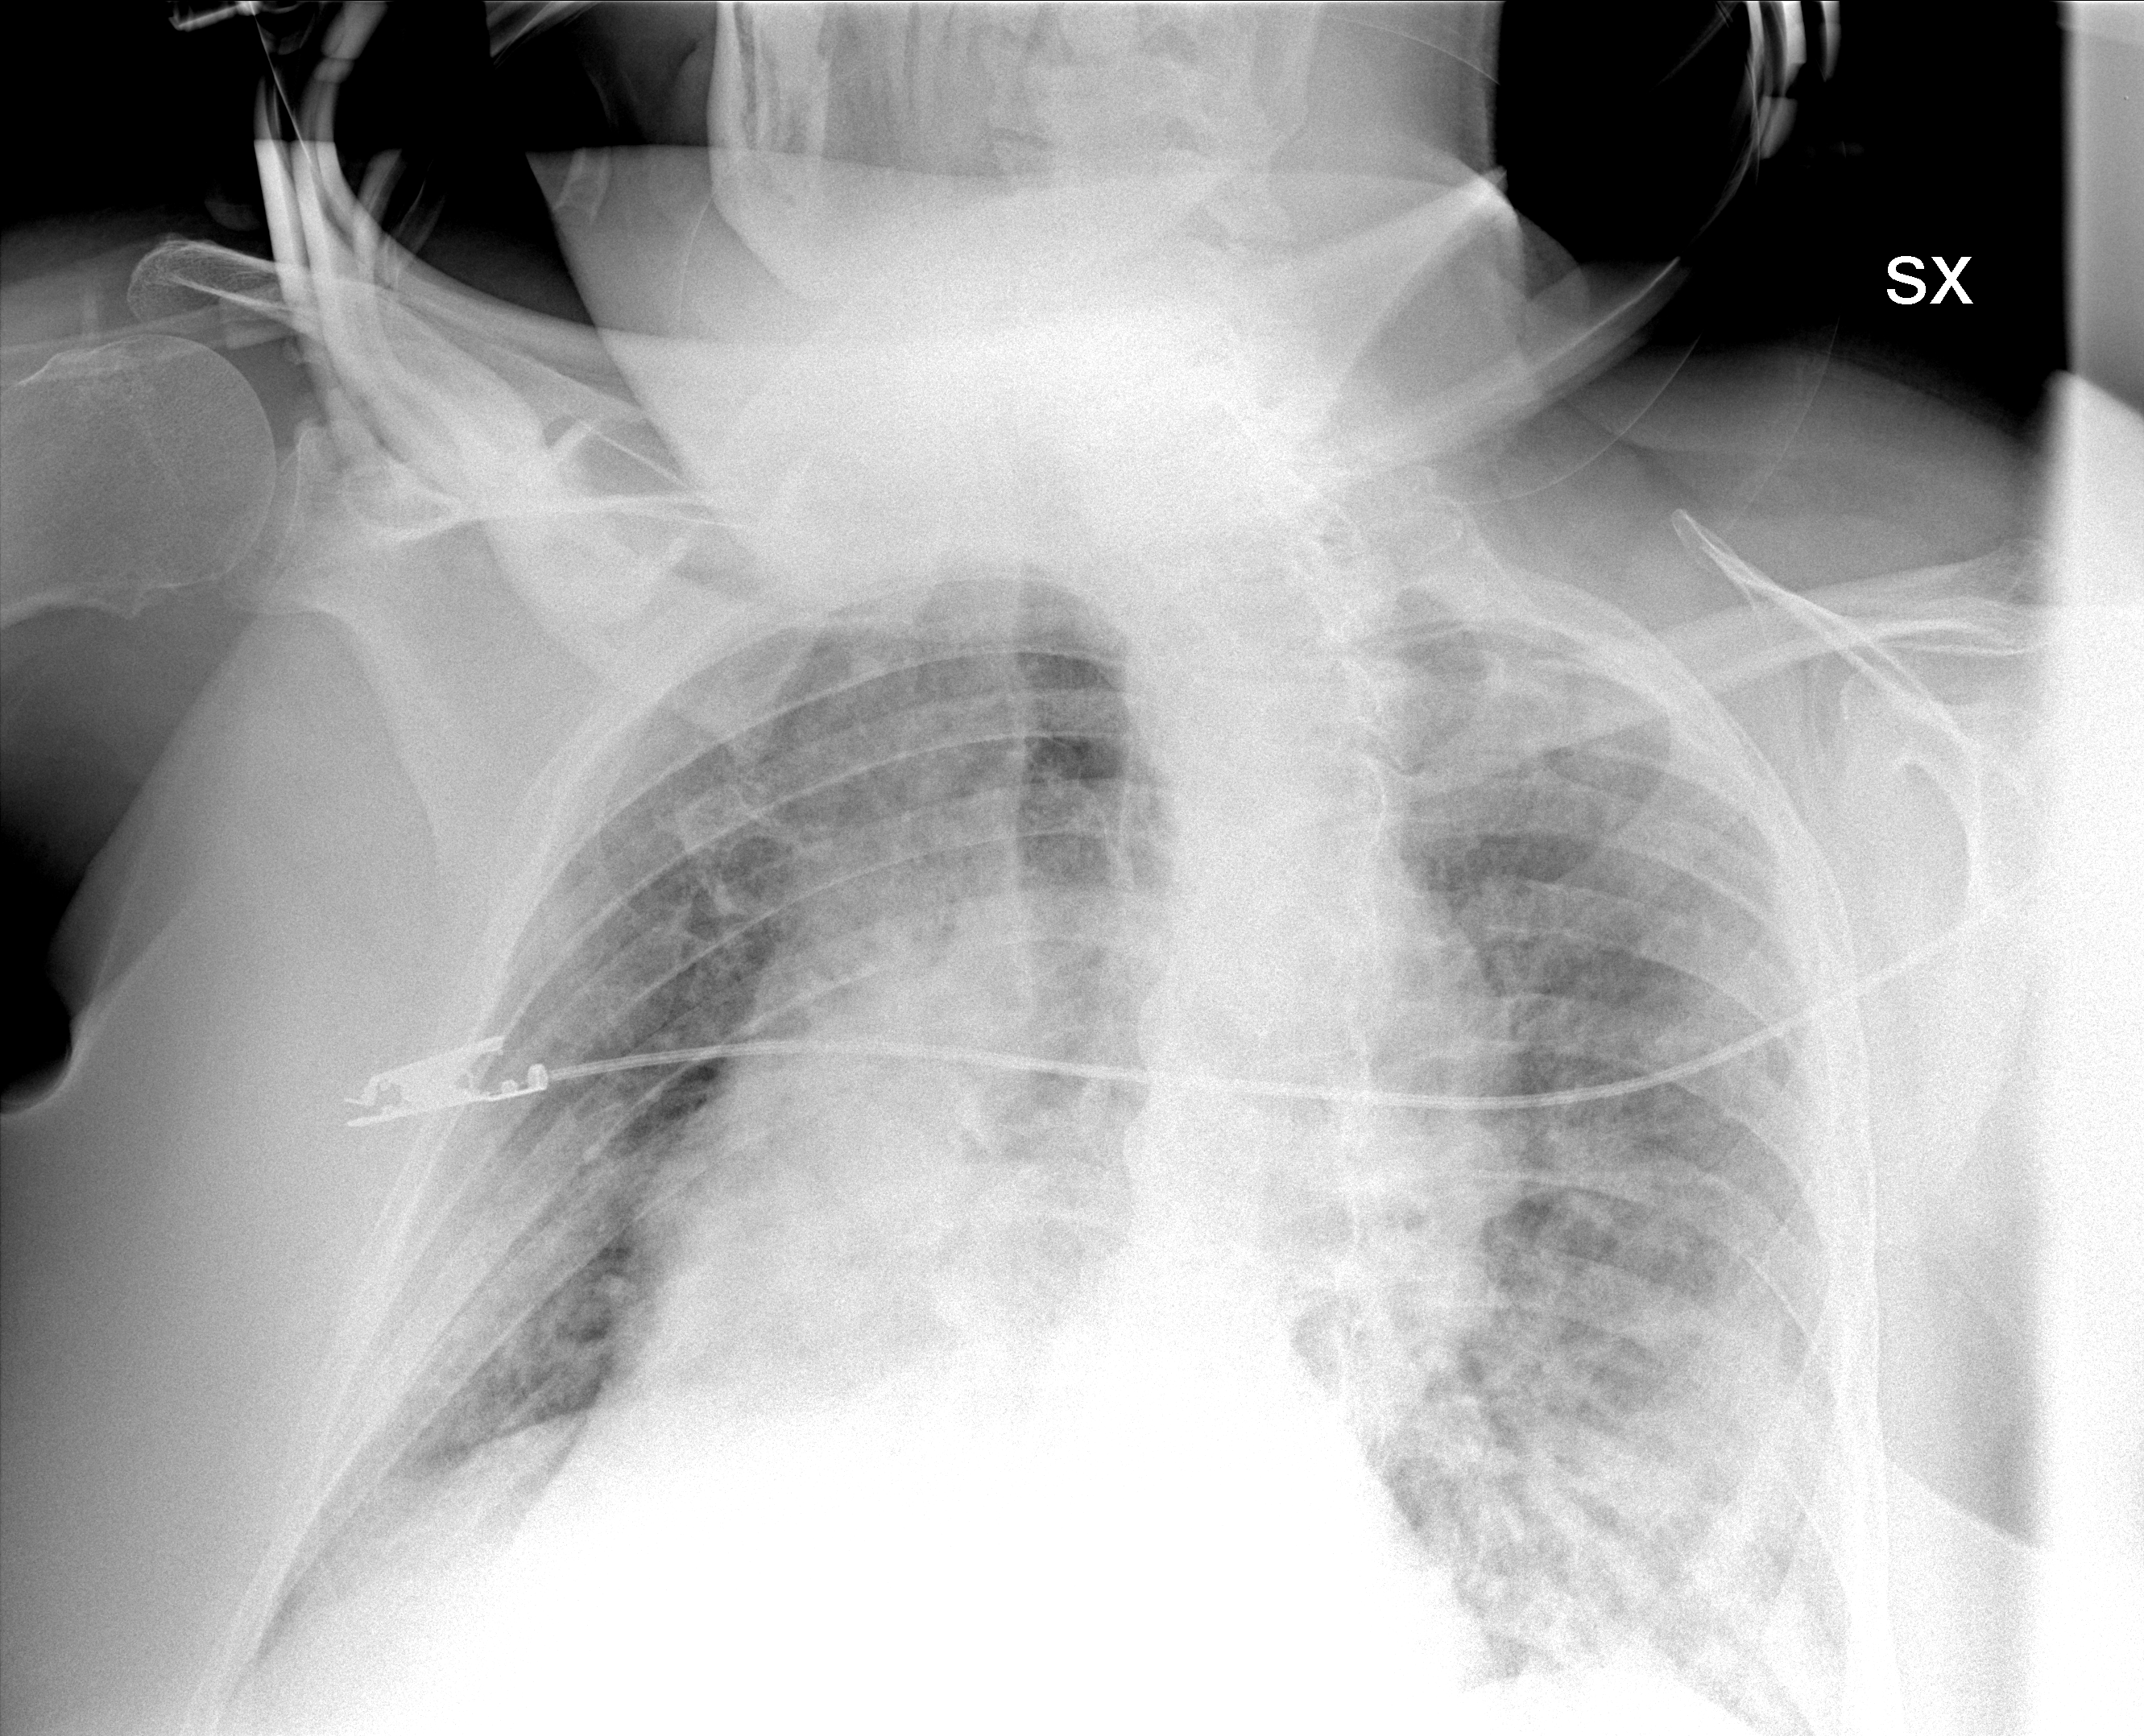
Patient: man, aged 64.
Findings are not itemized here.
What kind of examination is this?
This is a chest radiograph in the AP projection.
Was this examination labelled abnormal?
Yes. Radiologists classed the examination as showing a radiological finding.
Laboratory testing of a nasopharyngeal swab was positive for SARS-CoV-2.